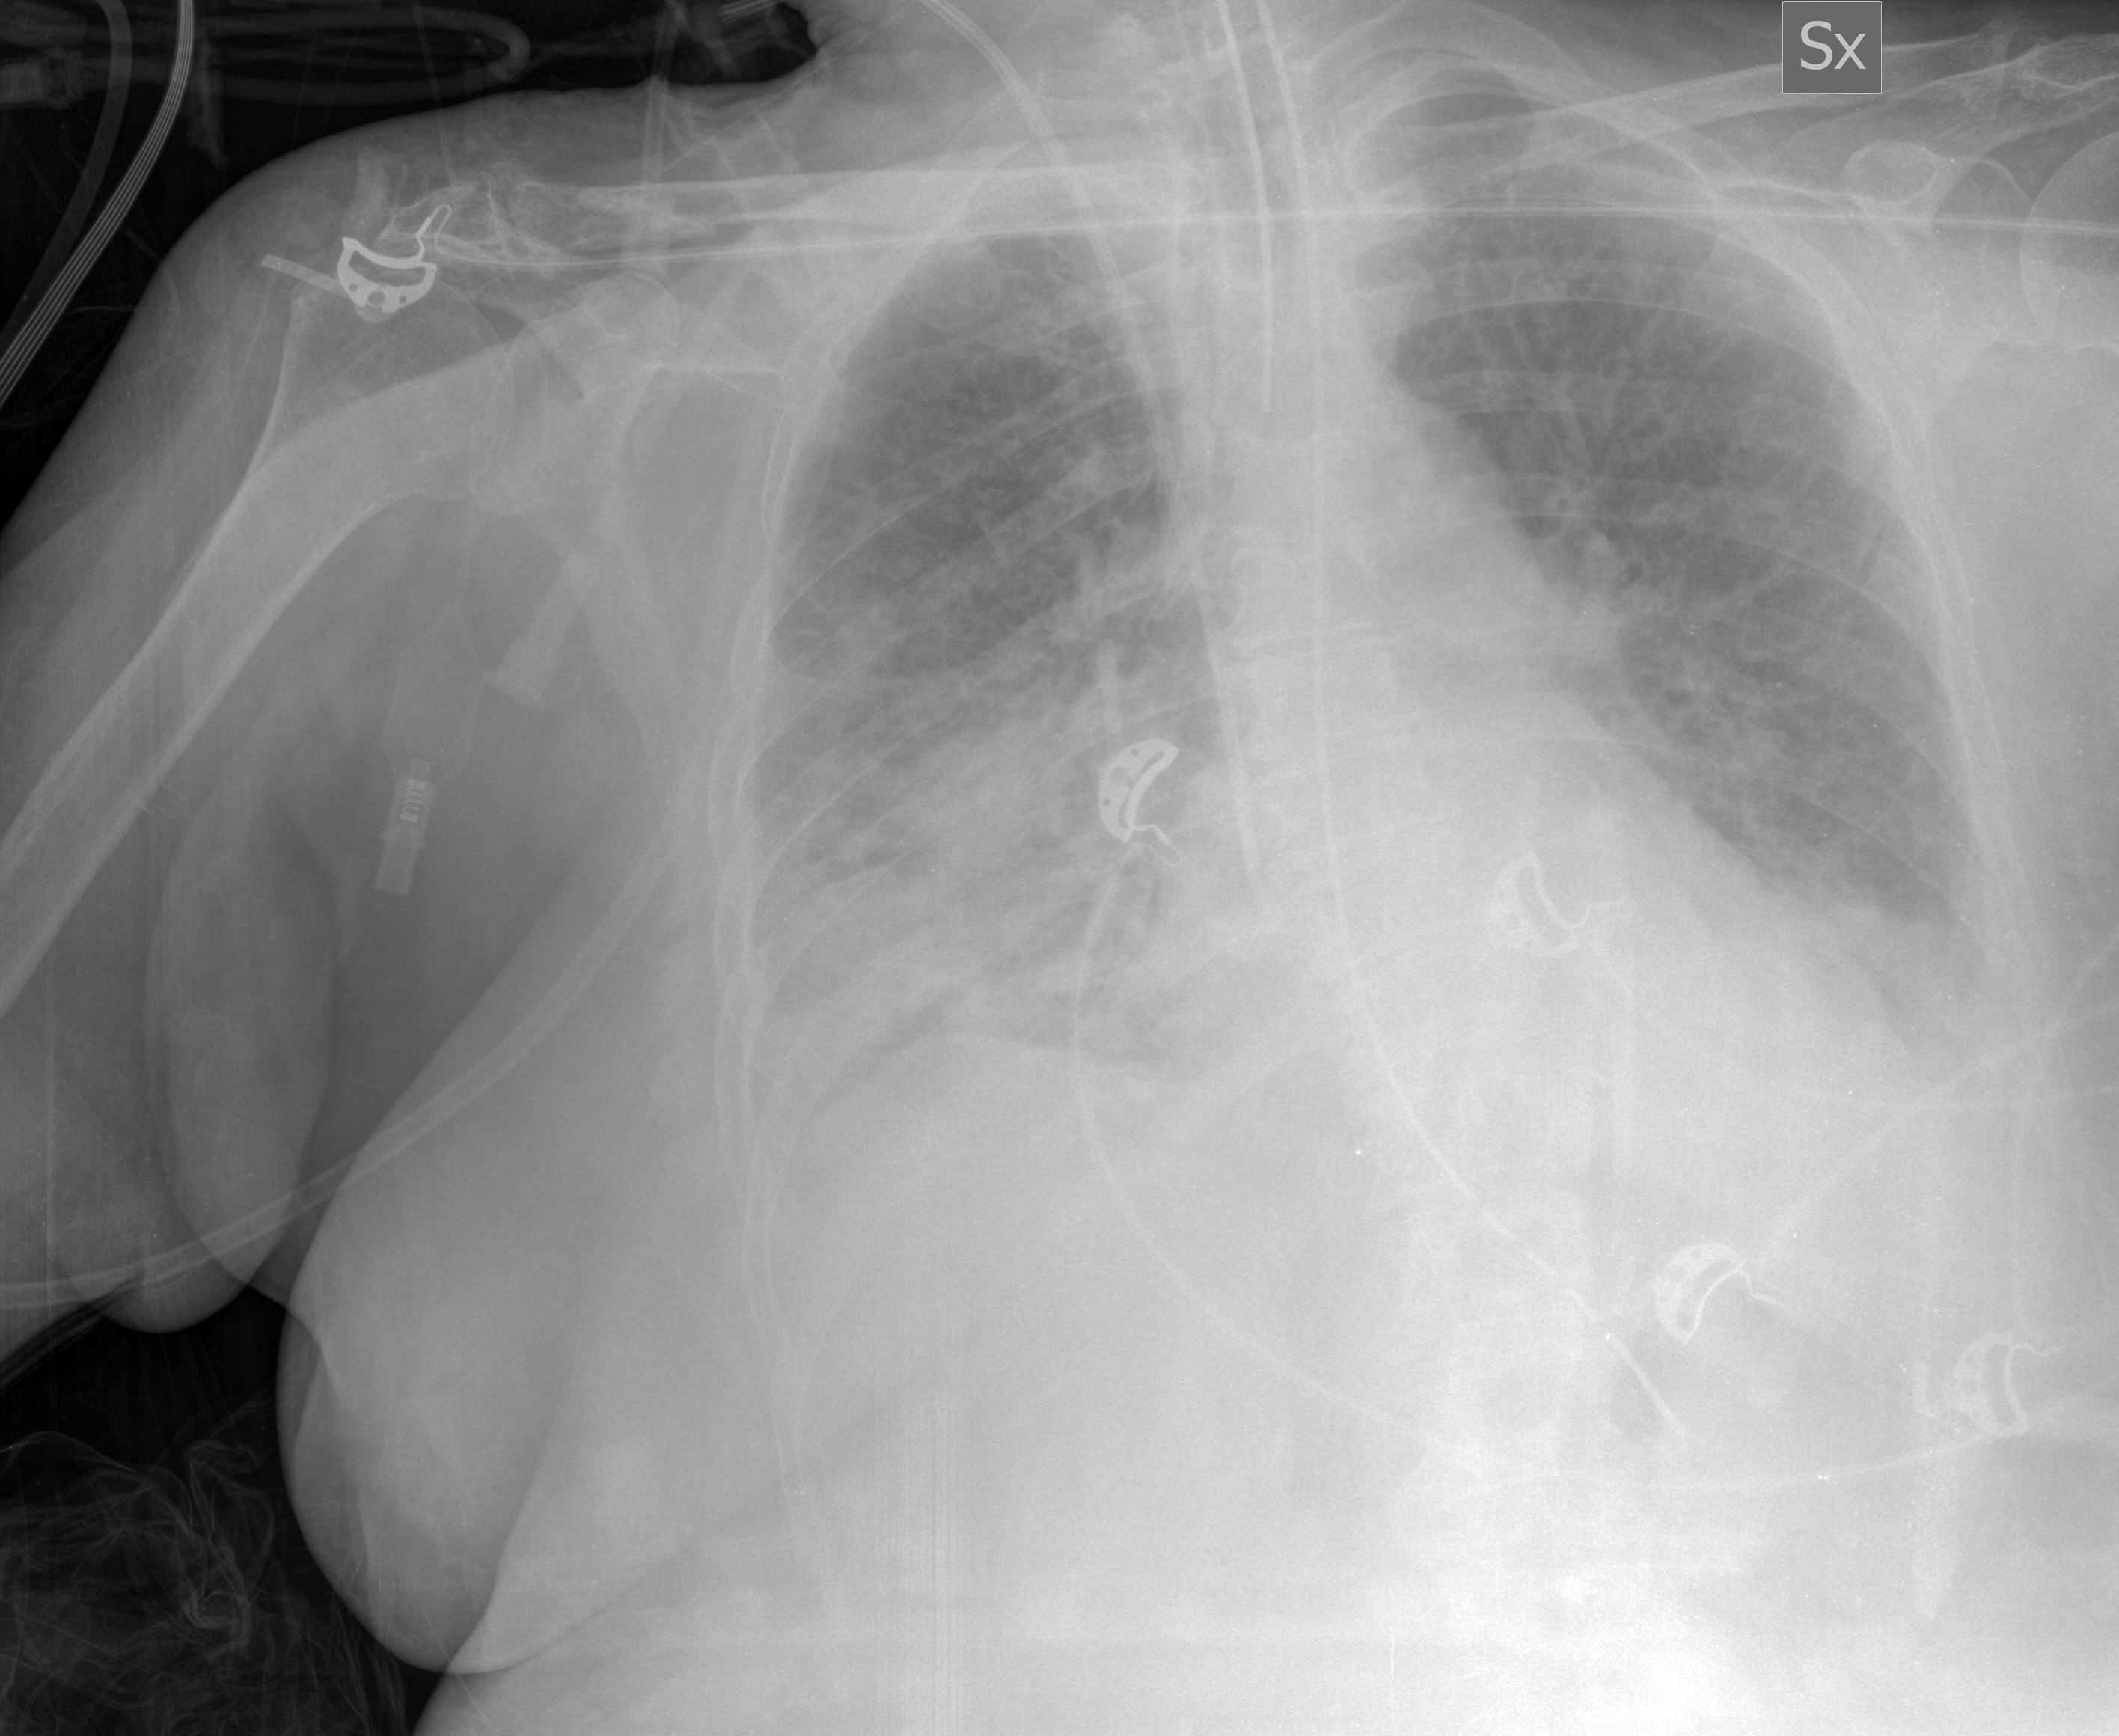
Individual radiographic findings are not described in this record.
Examination: CXR
Projection: anteroposterior (AP)
COVID-19 swab: positive (virus detected)